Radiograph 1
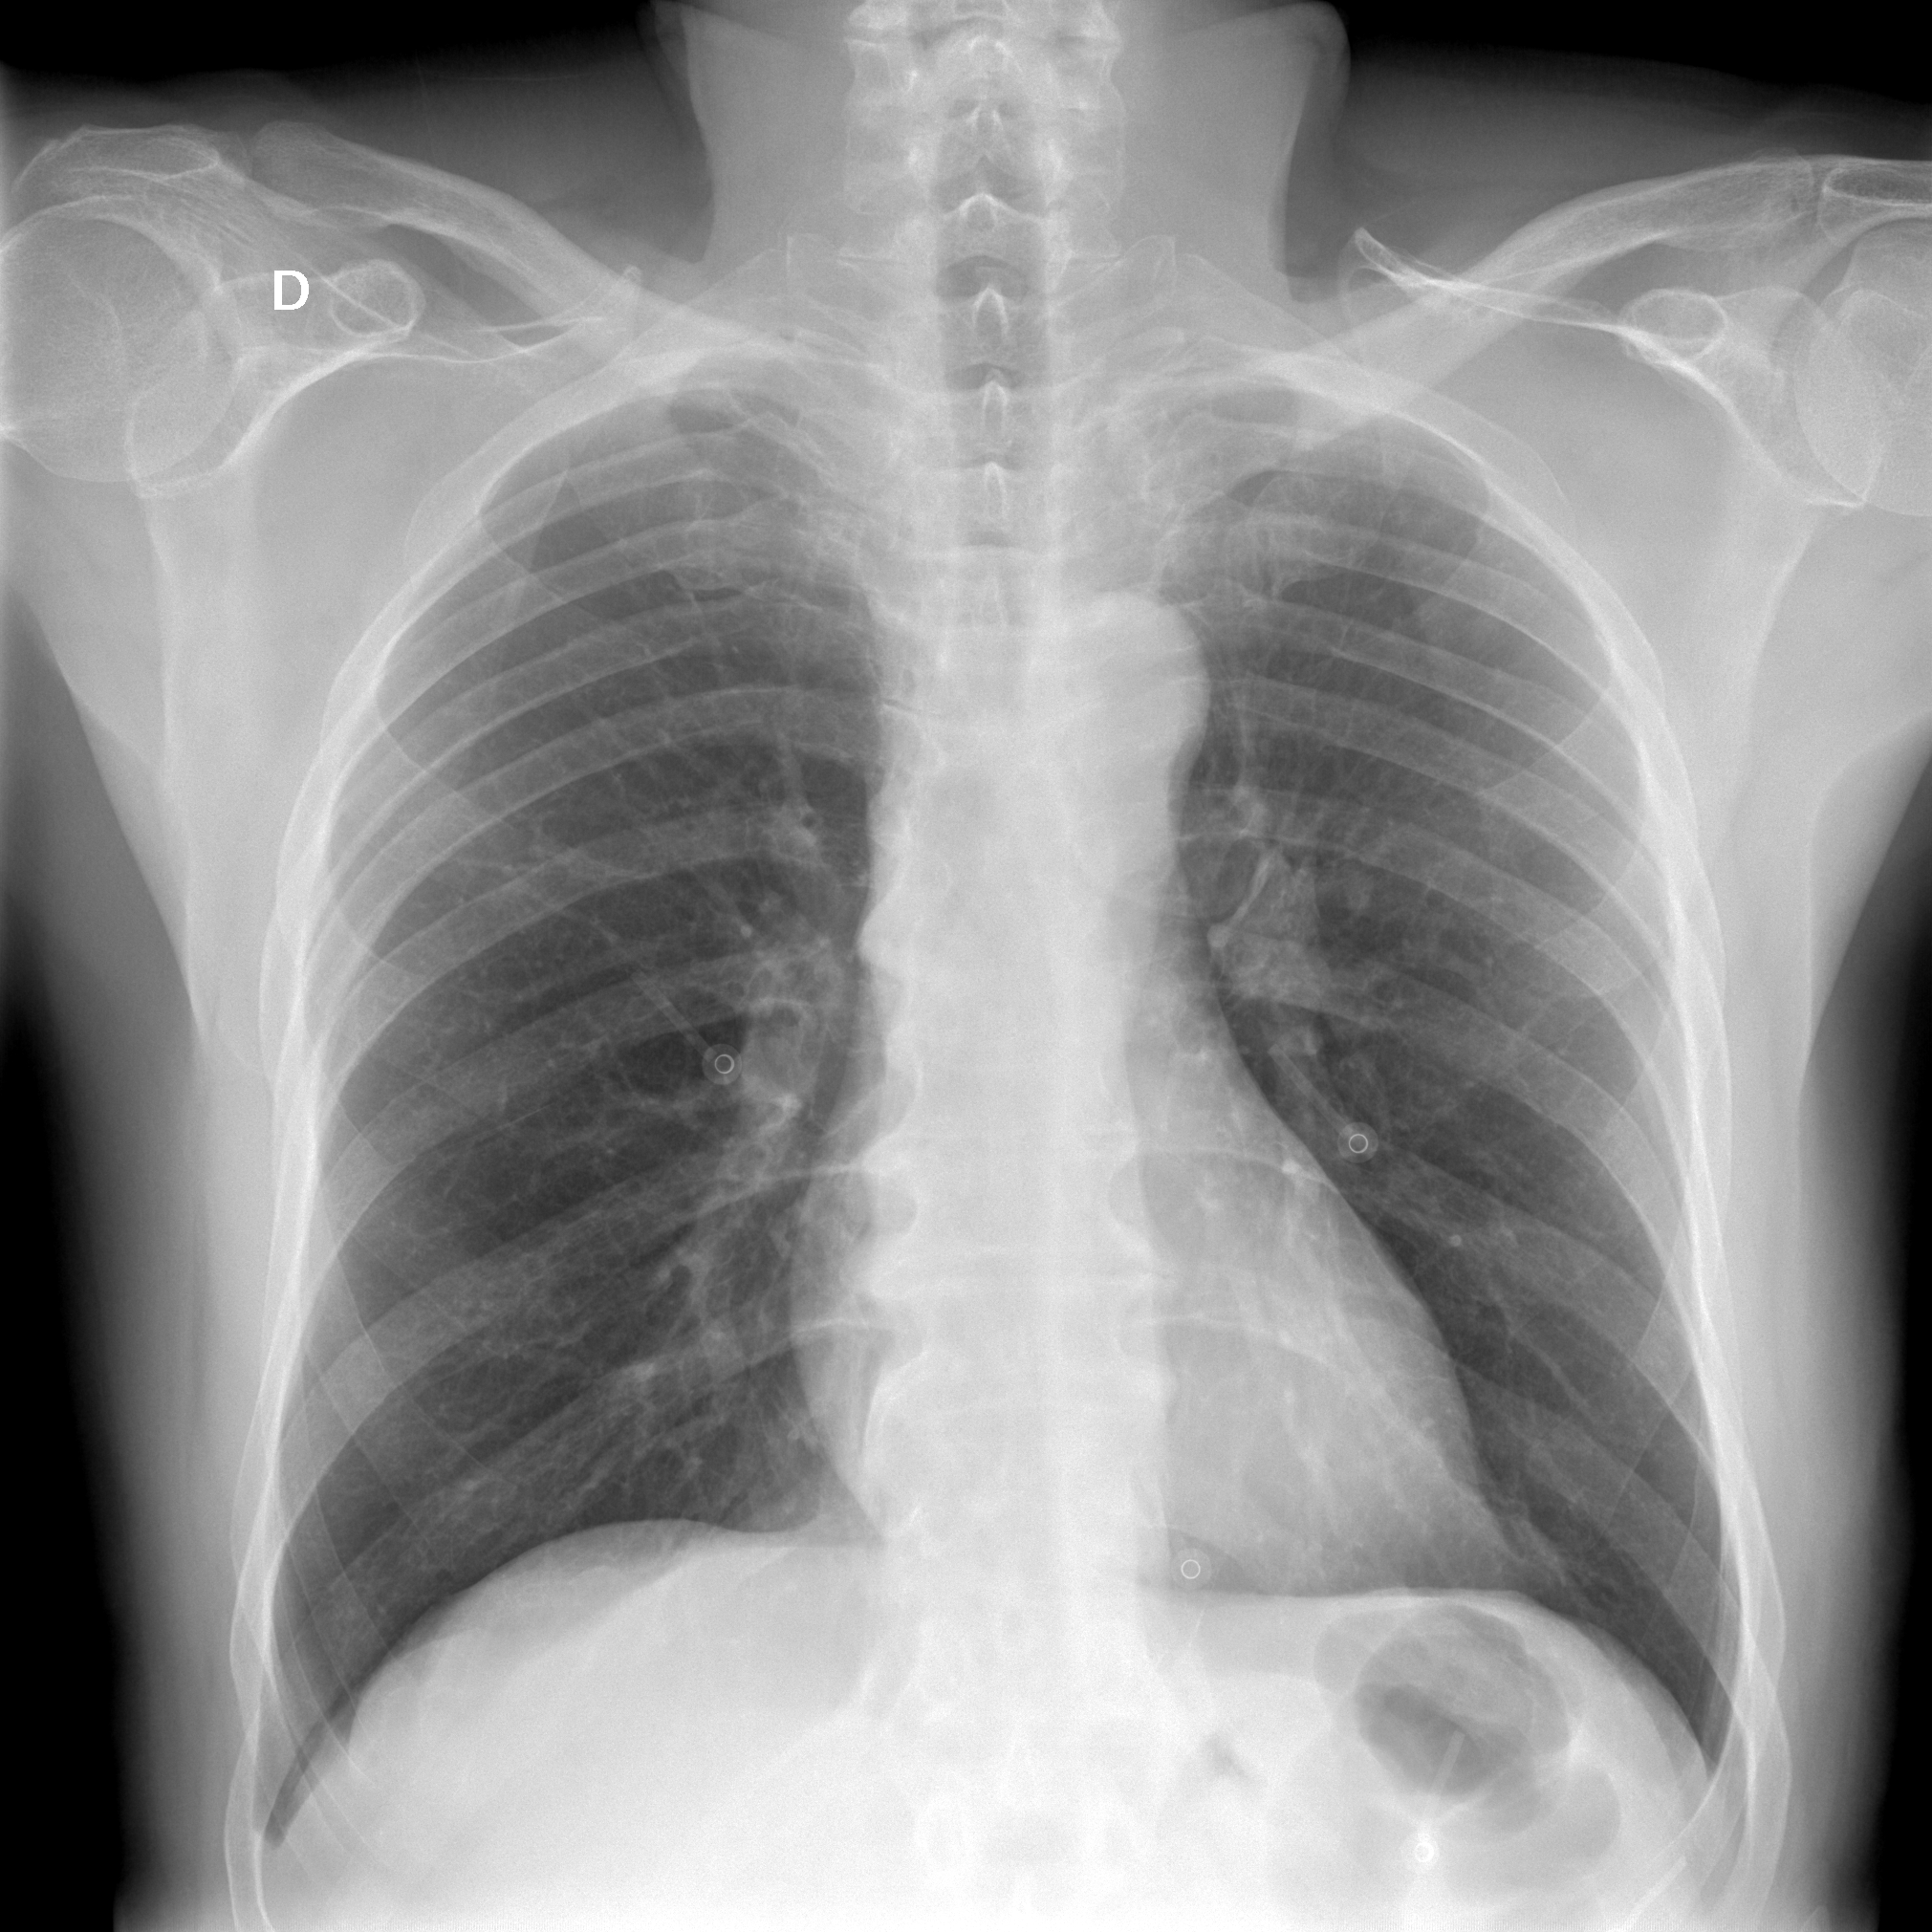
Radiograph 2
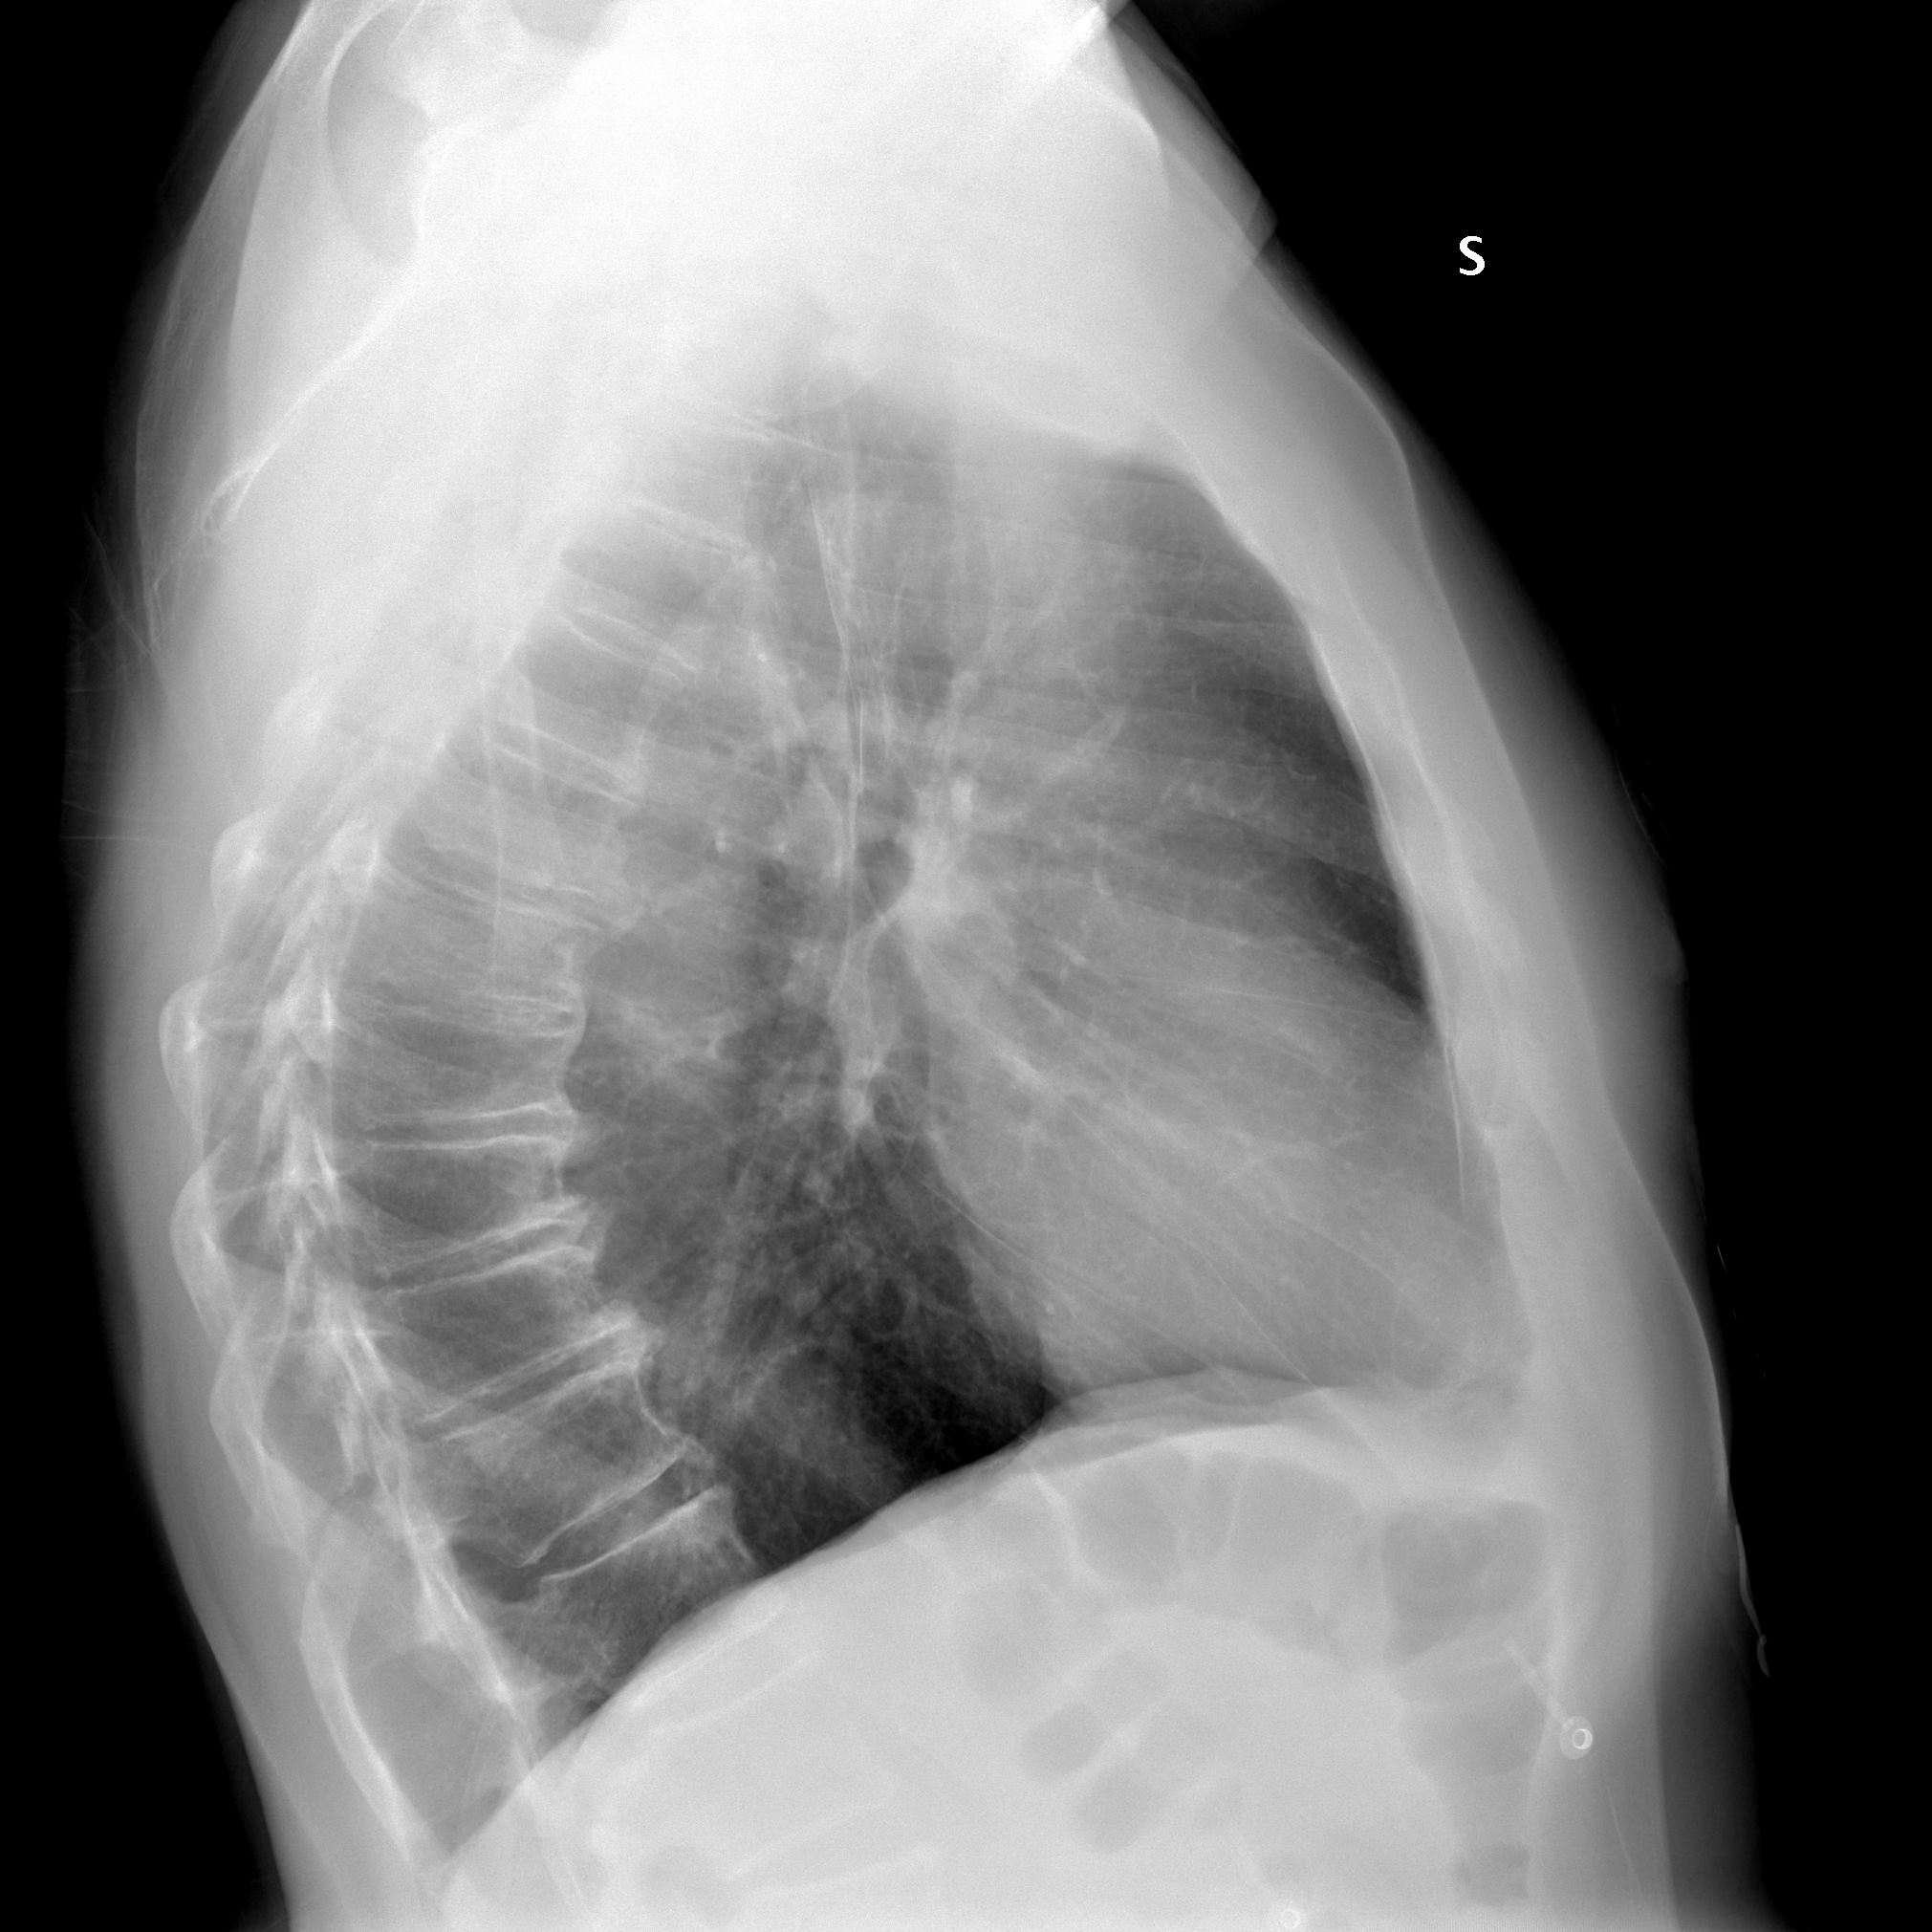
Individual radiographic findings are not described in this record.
Study: CXR
View: PA (Radiograph 1), lateral (Radiograph 2)
SARS-CoV-2 swab result: negative
Finding label: no apparent lung pathology